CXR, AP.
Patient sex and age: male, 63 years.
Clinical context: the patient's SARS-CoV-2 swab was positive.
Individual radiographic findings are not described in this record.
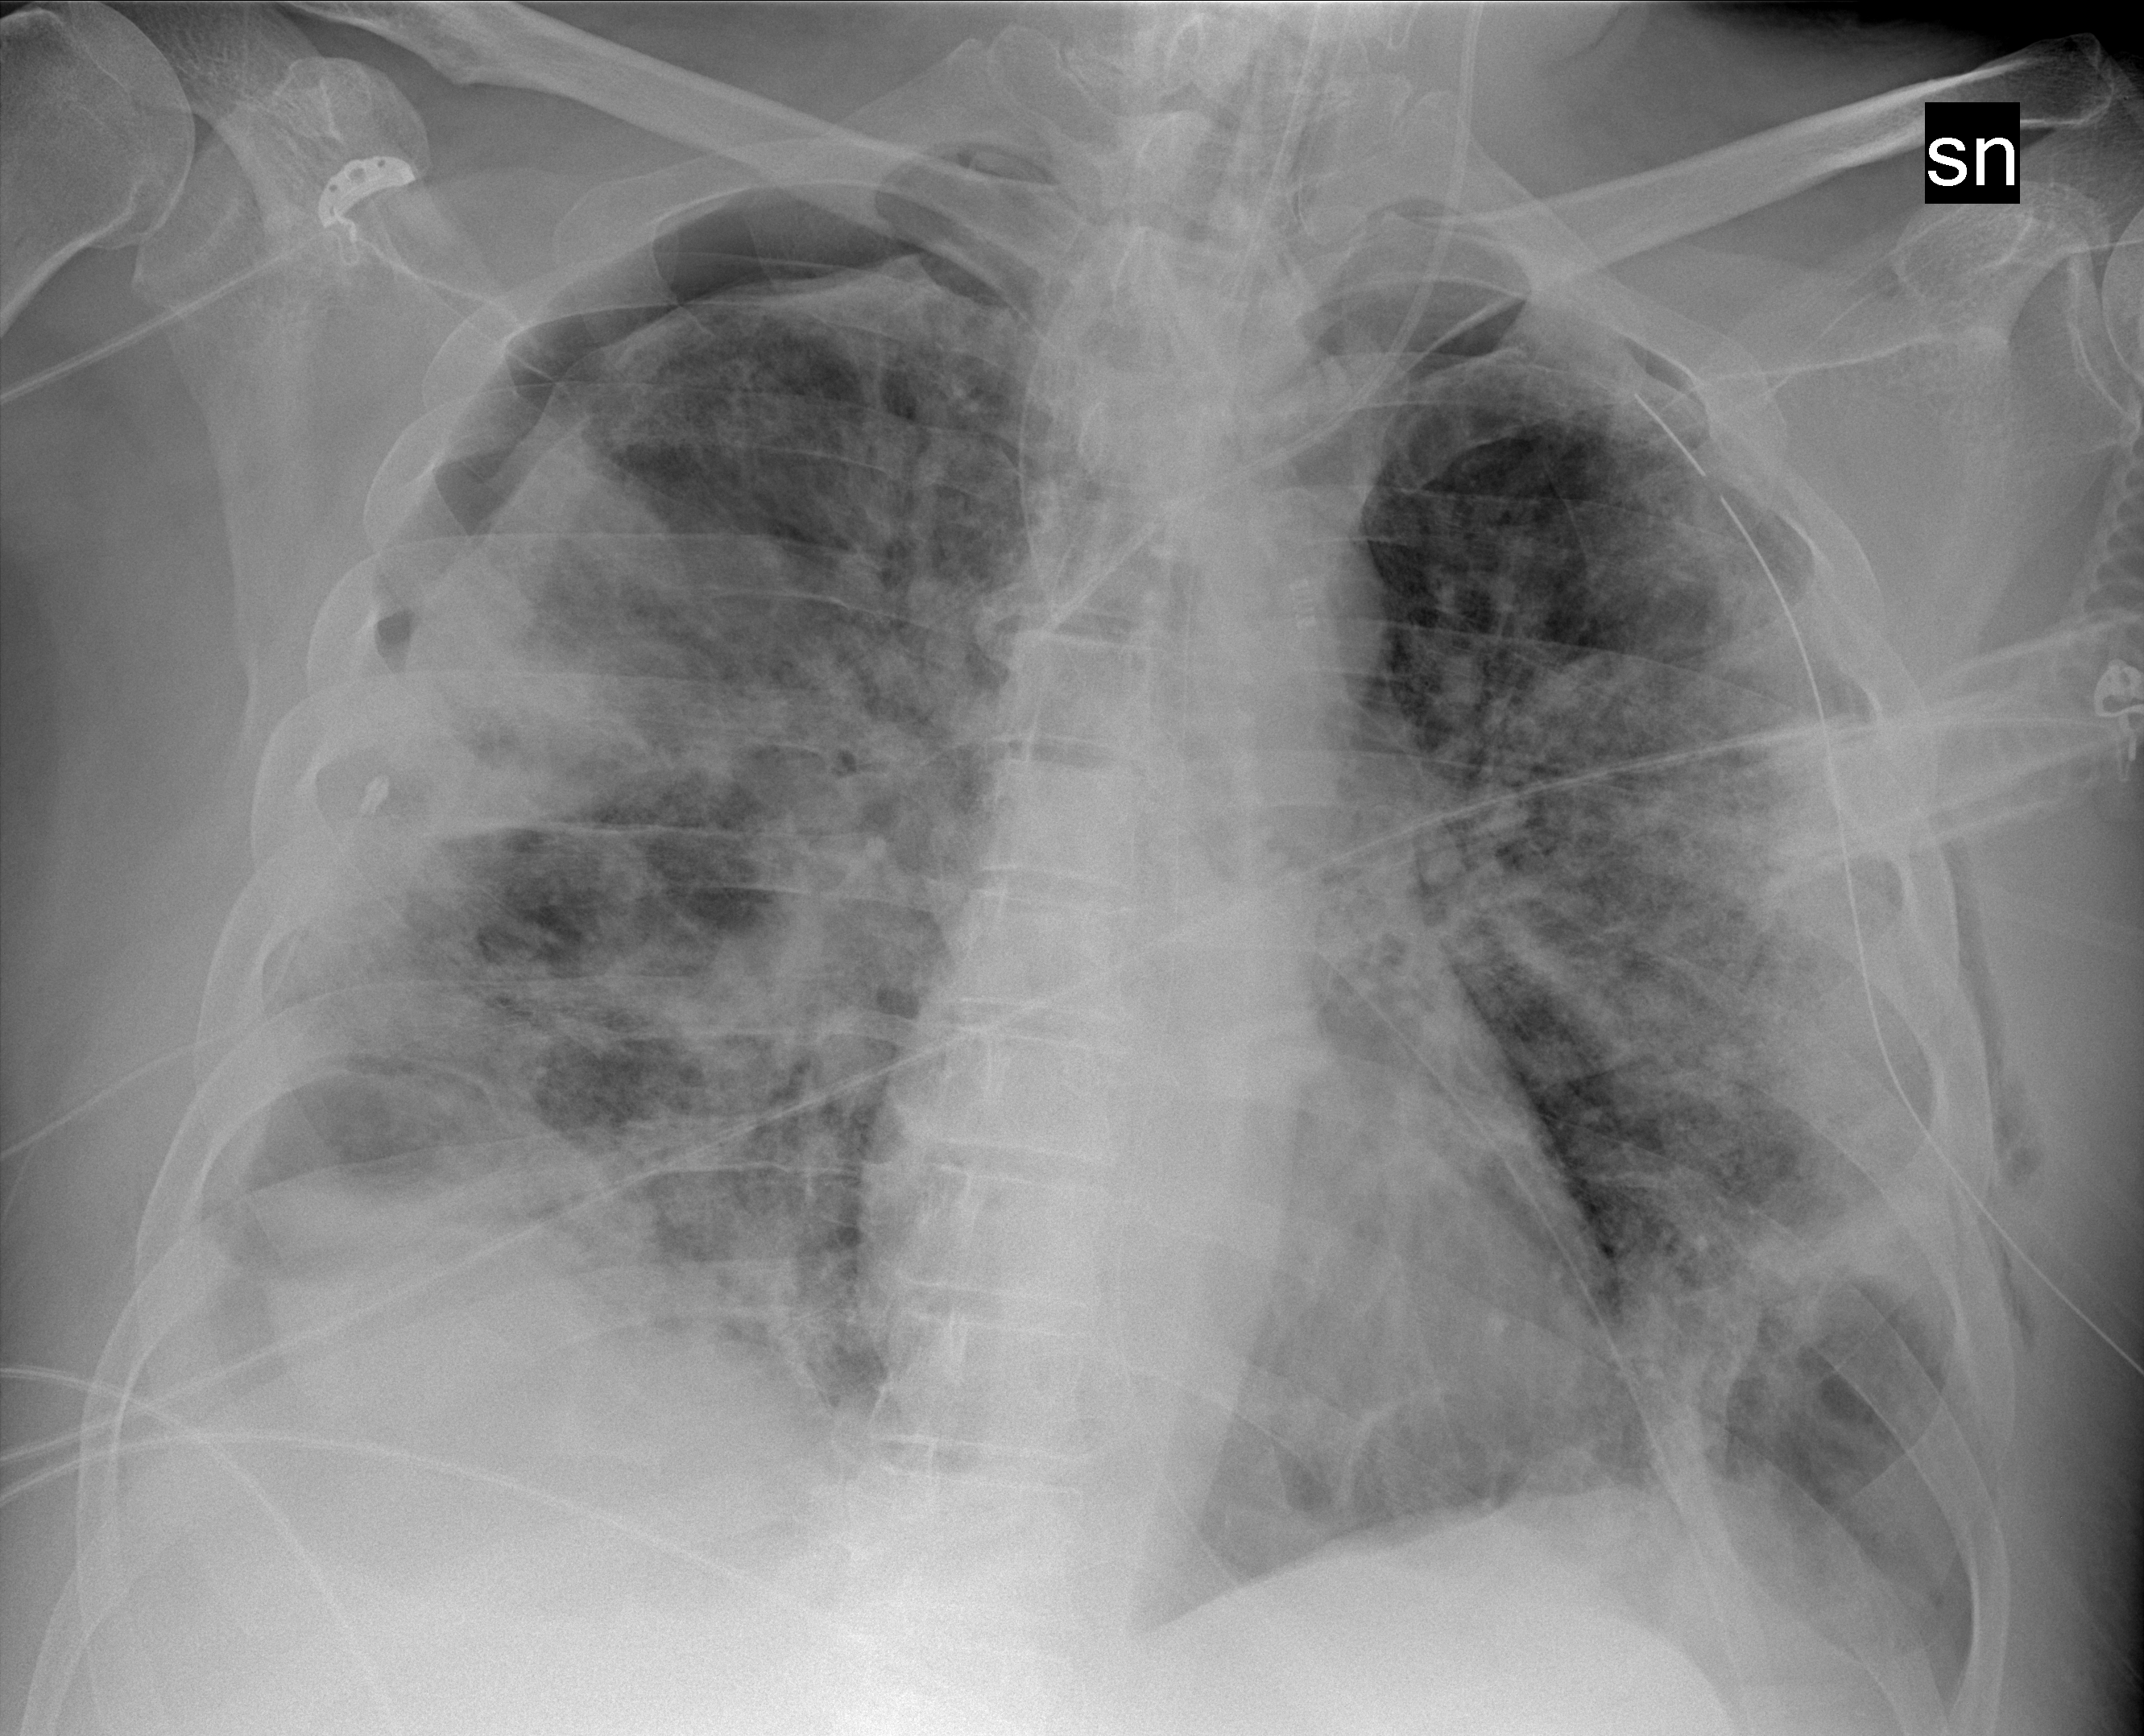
Radiologists classed the examination as showing a radiological finding.